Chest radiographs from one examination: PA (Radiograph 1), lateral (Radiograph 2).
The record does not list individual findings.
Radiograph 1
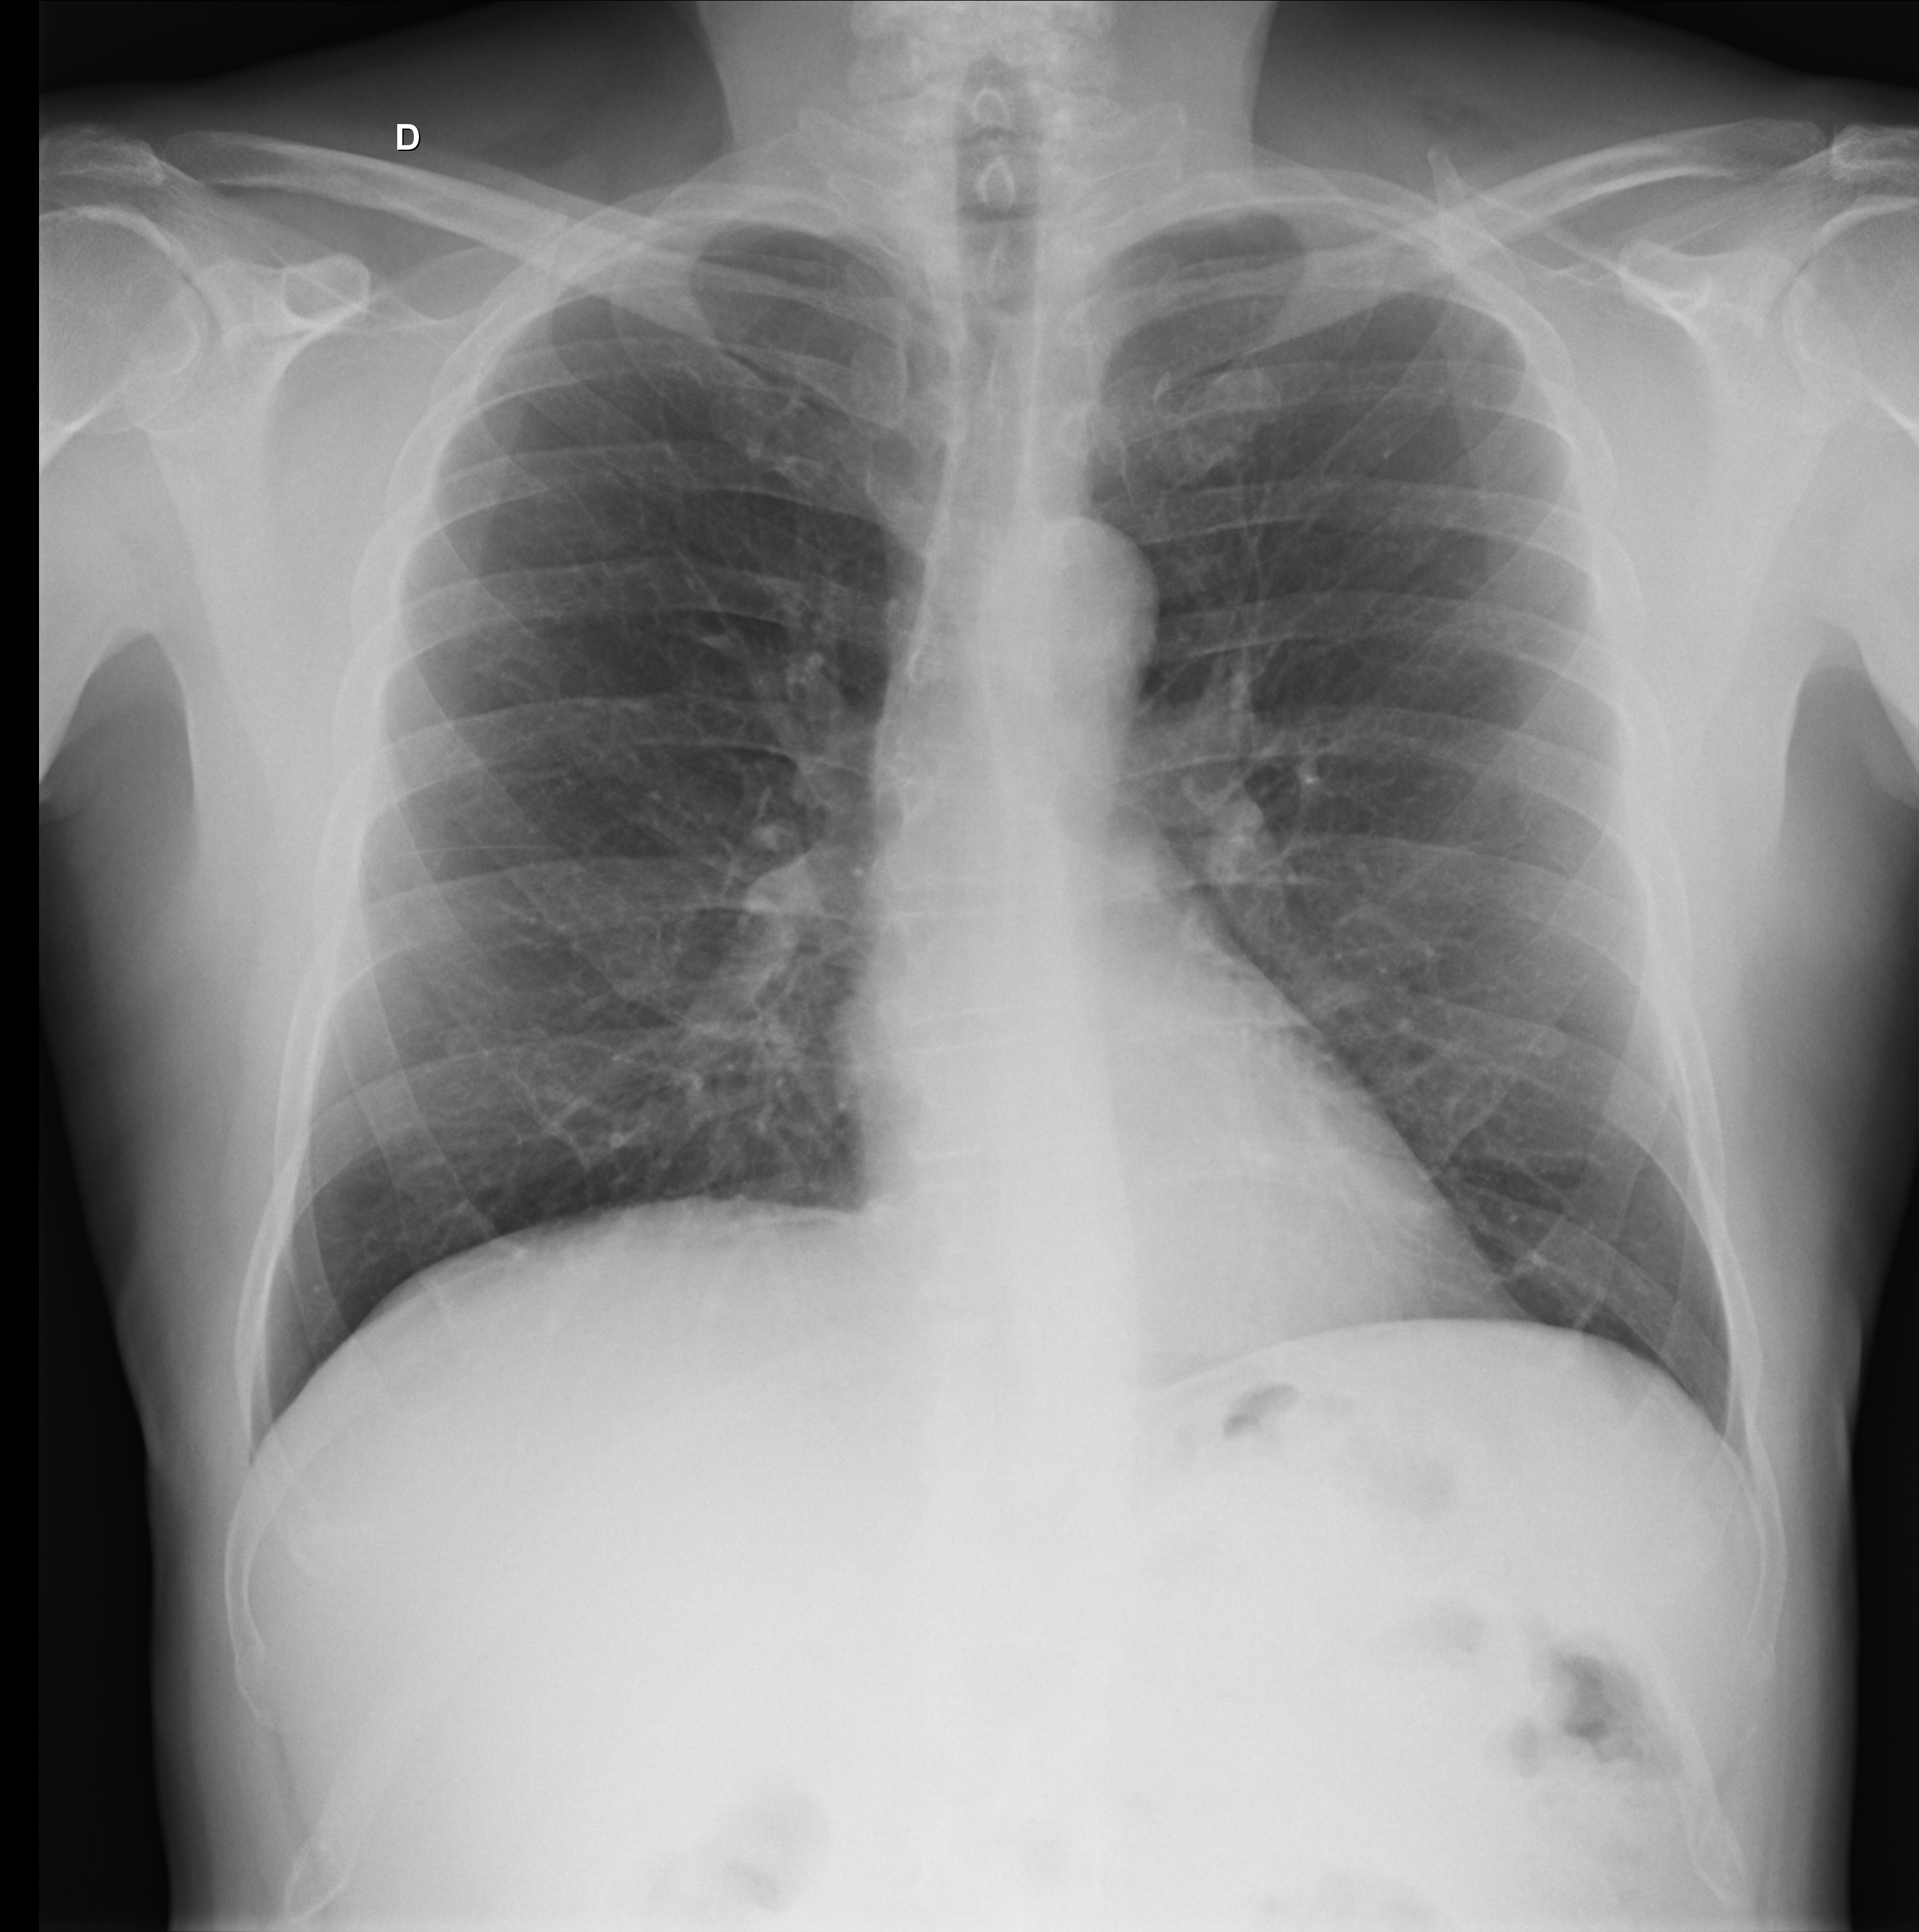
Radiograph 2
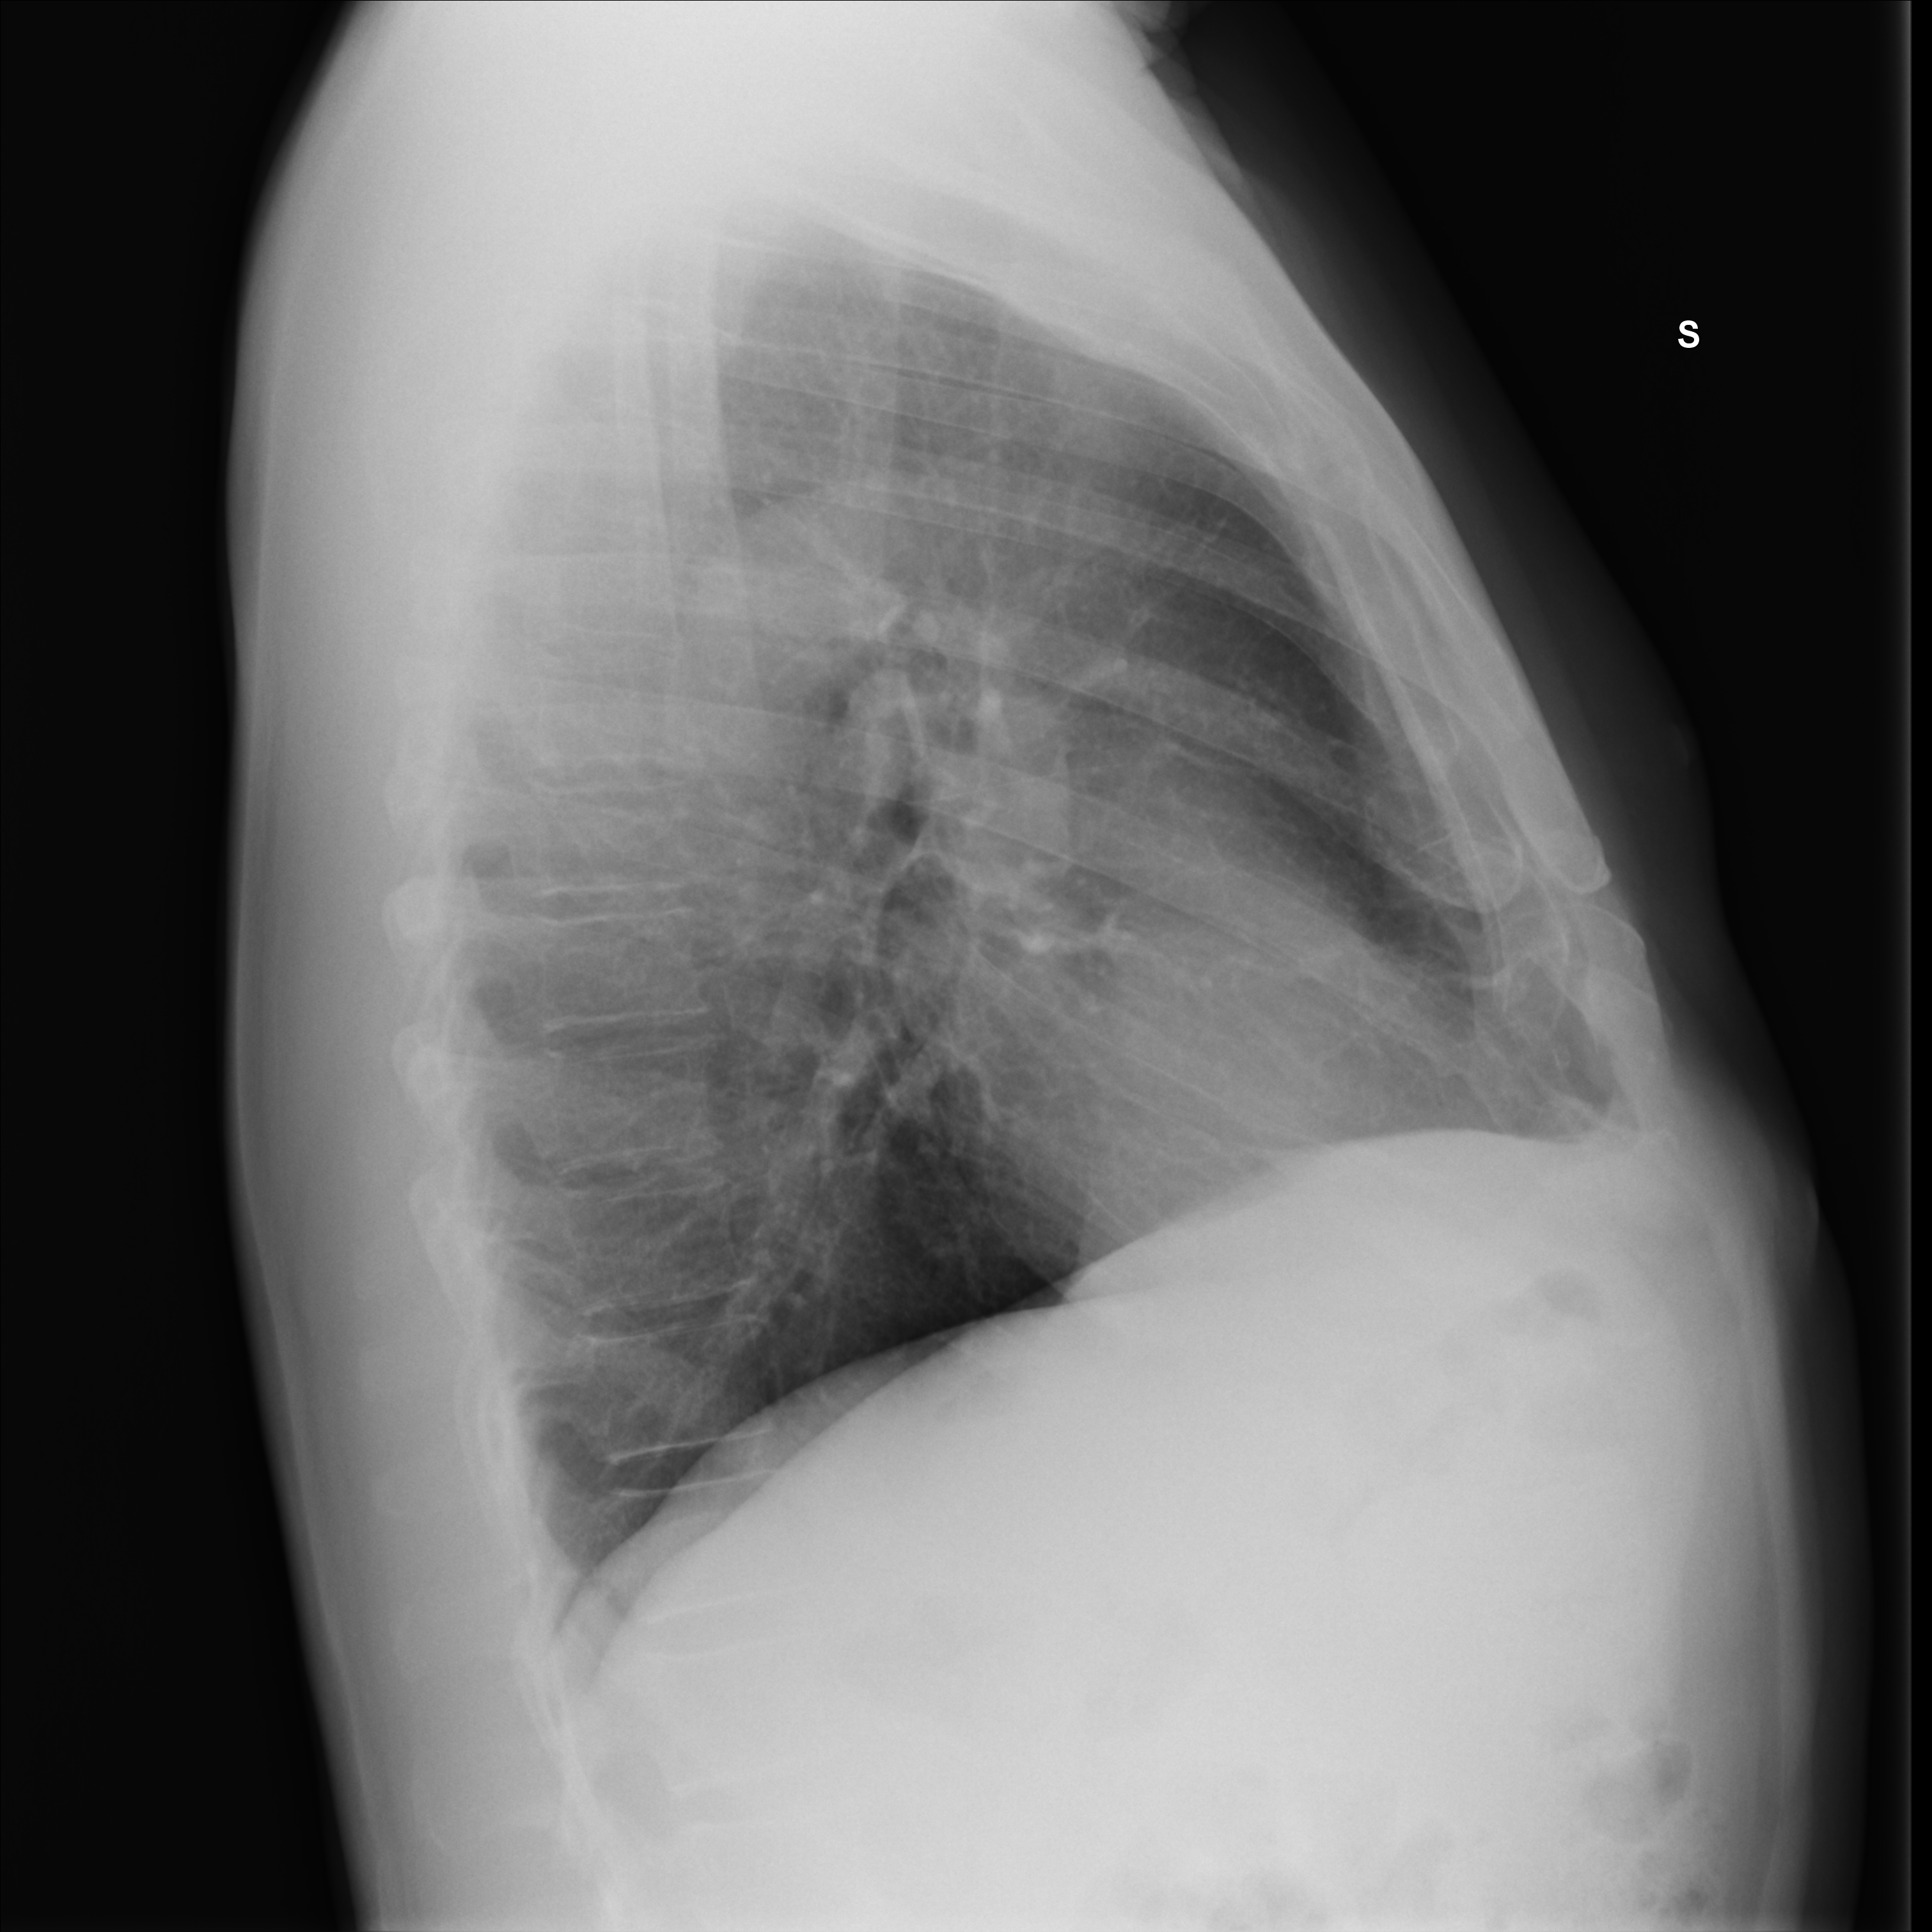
The nasopharyngeal swab was negative for SARS-CoV-2.
No apparent lung pathology was recorded.